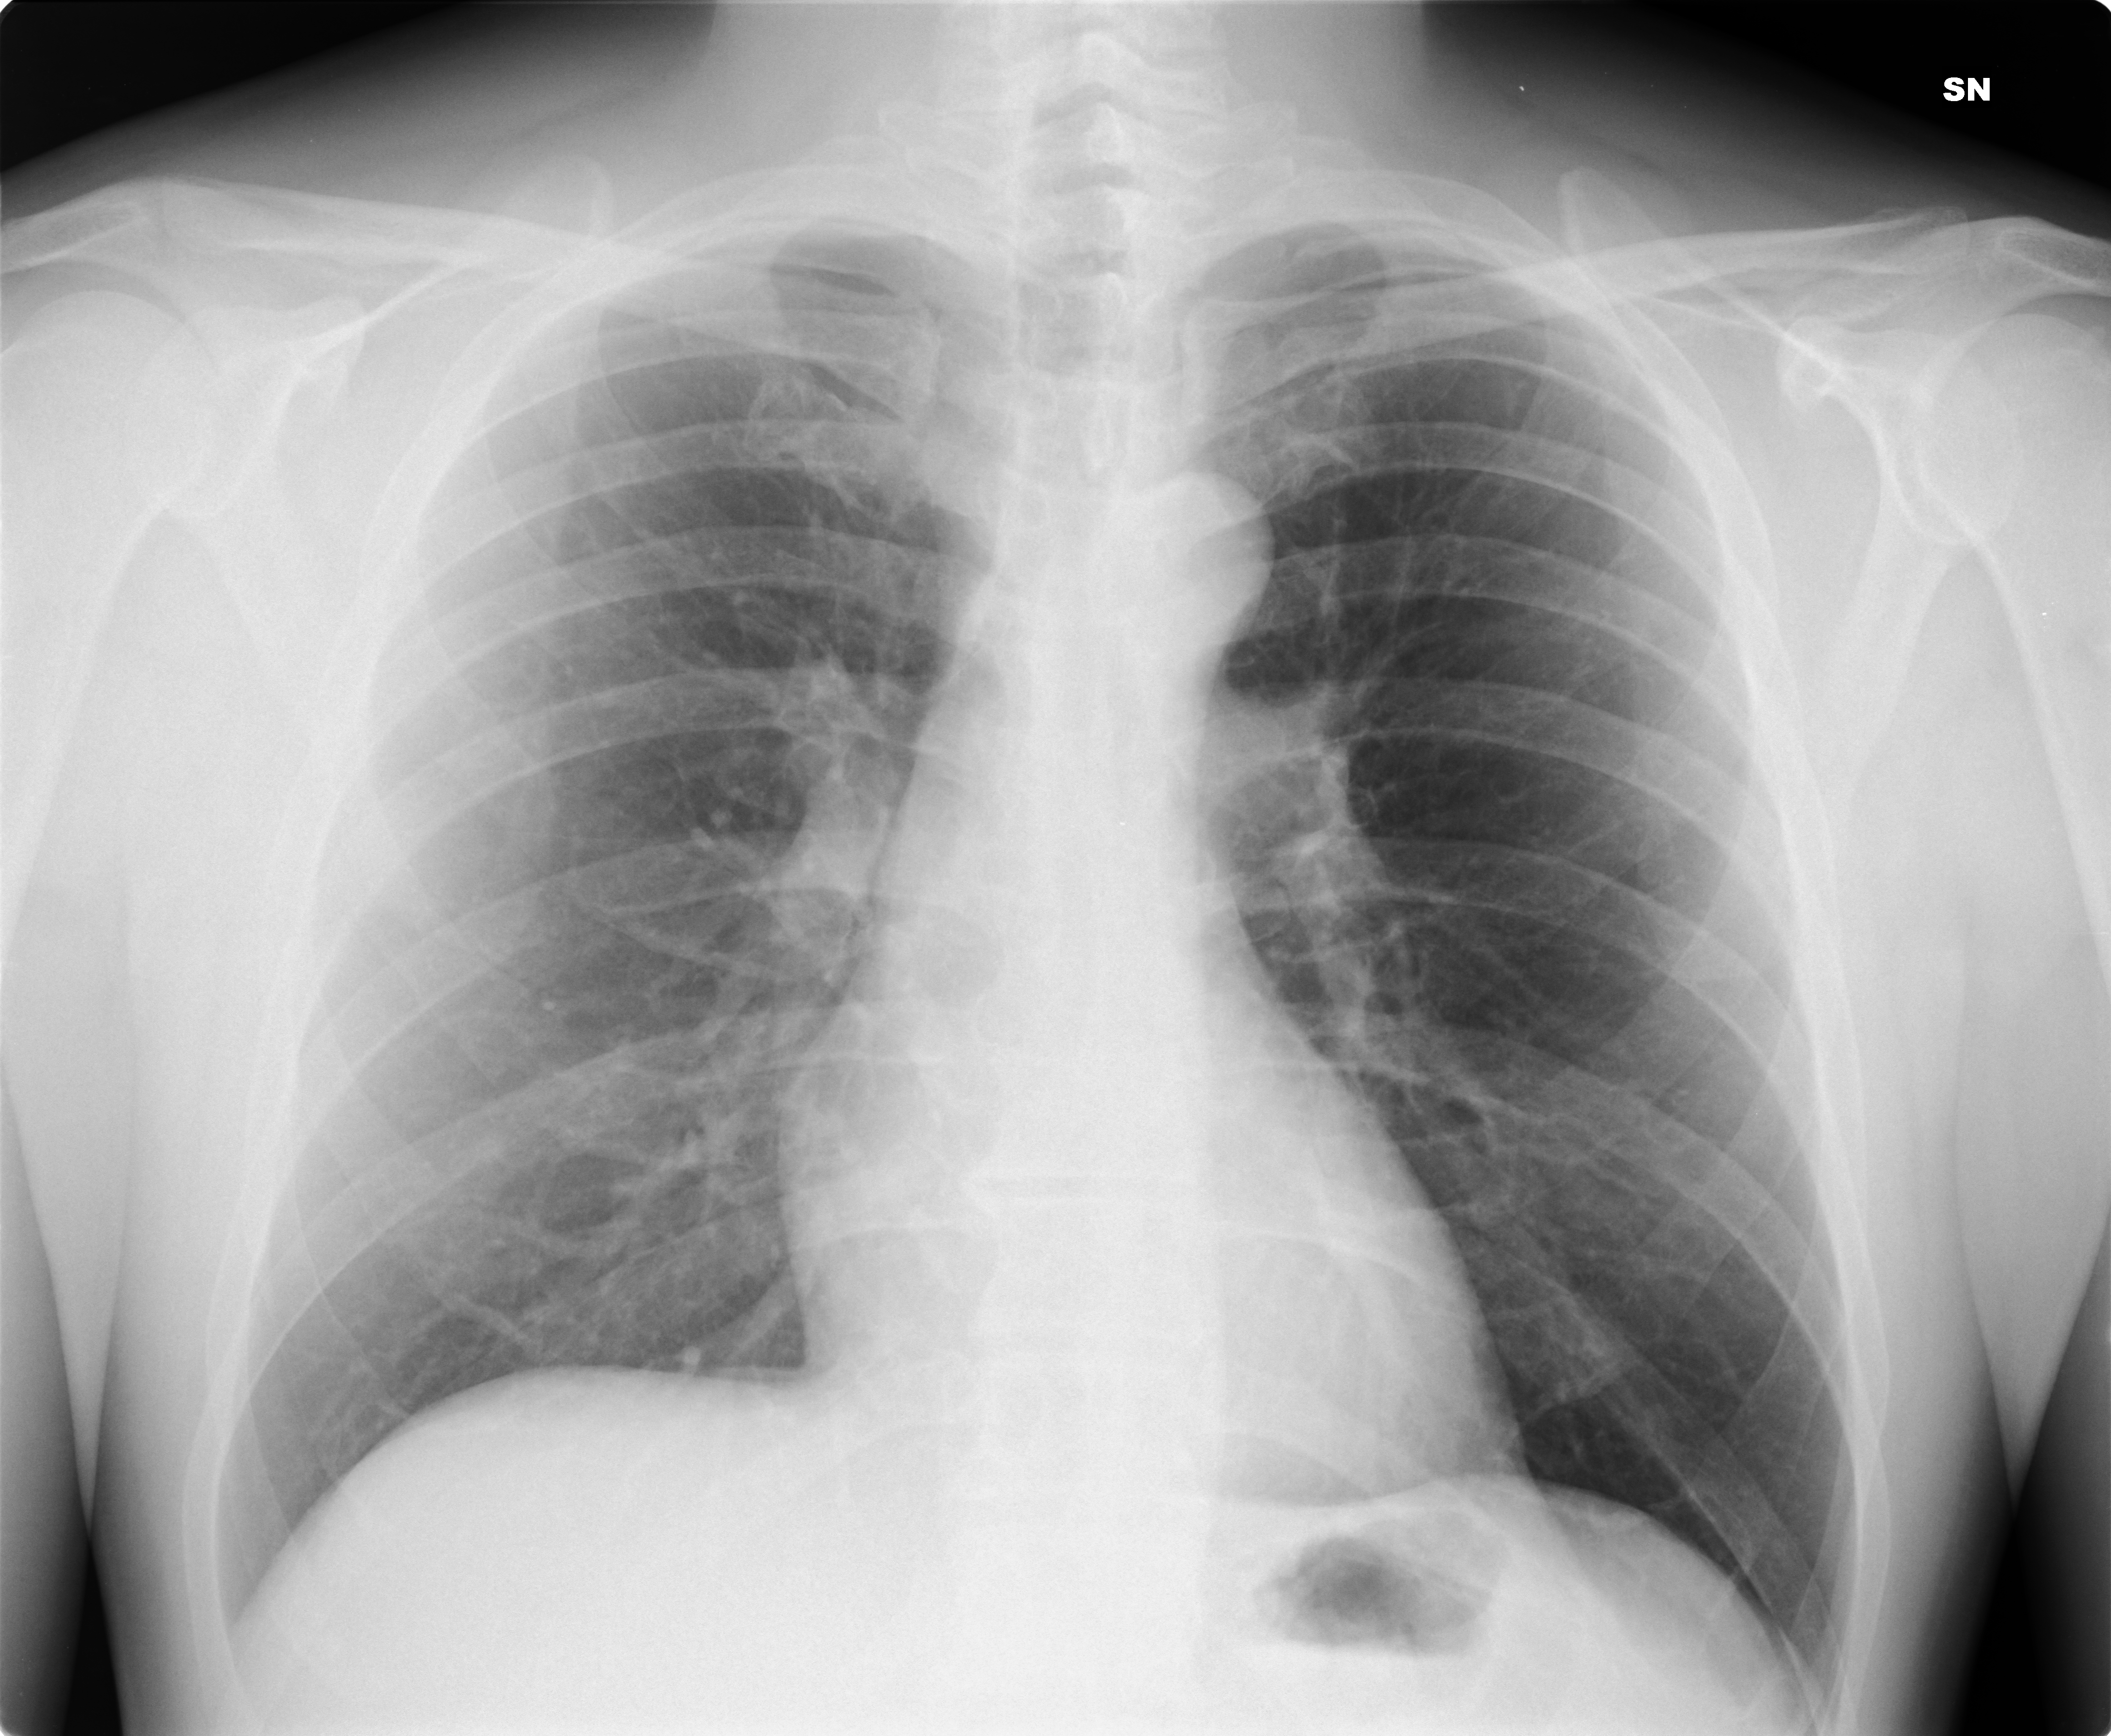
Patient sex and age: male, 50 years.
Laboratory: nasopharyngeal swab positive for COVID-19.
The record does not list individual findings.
Chest X-ray (CXR).
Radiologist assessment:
No apparent lung finding recorded.